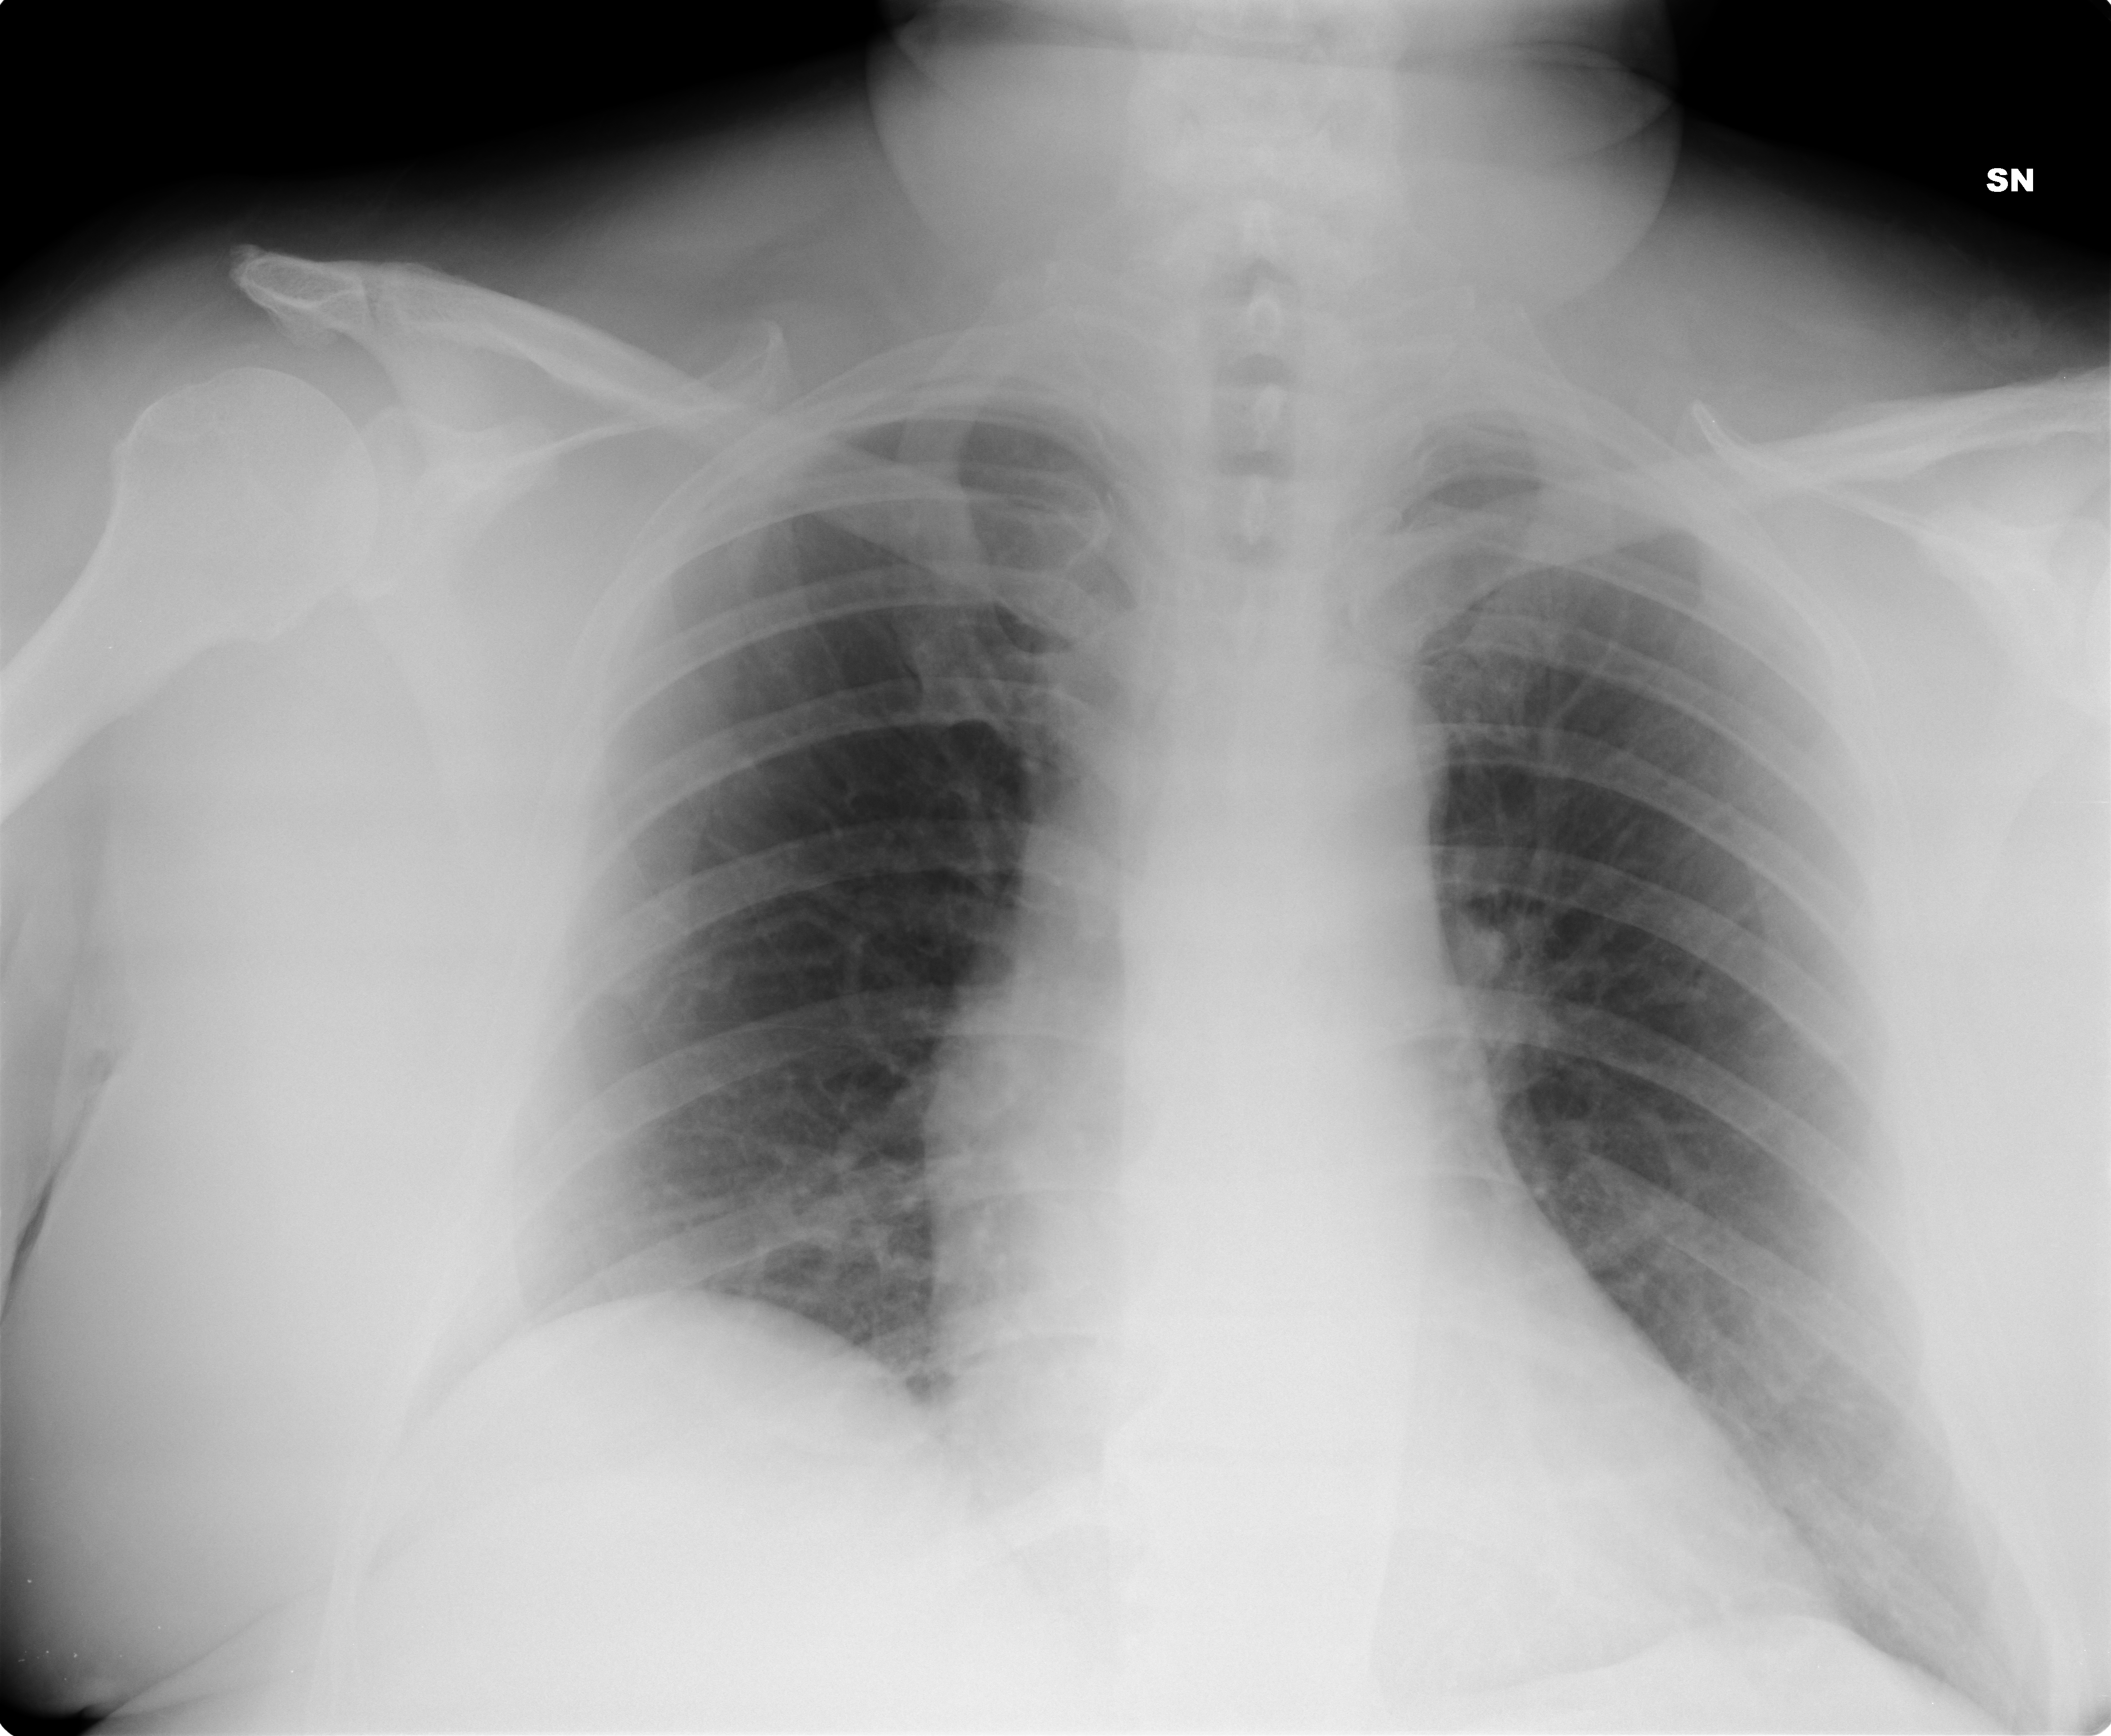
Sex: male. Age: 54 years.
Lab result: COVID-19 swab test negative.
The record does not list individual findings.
This is a radiograph of the chest.
Radiologists recorded no apparent lung abnormality.